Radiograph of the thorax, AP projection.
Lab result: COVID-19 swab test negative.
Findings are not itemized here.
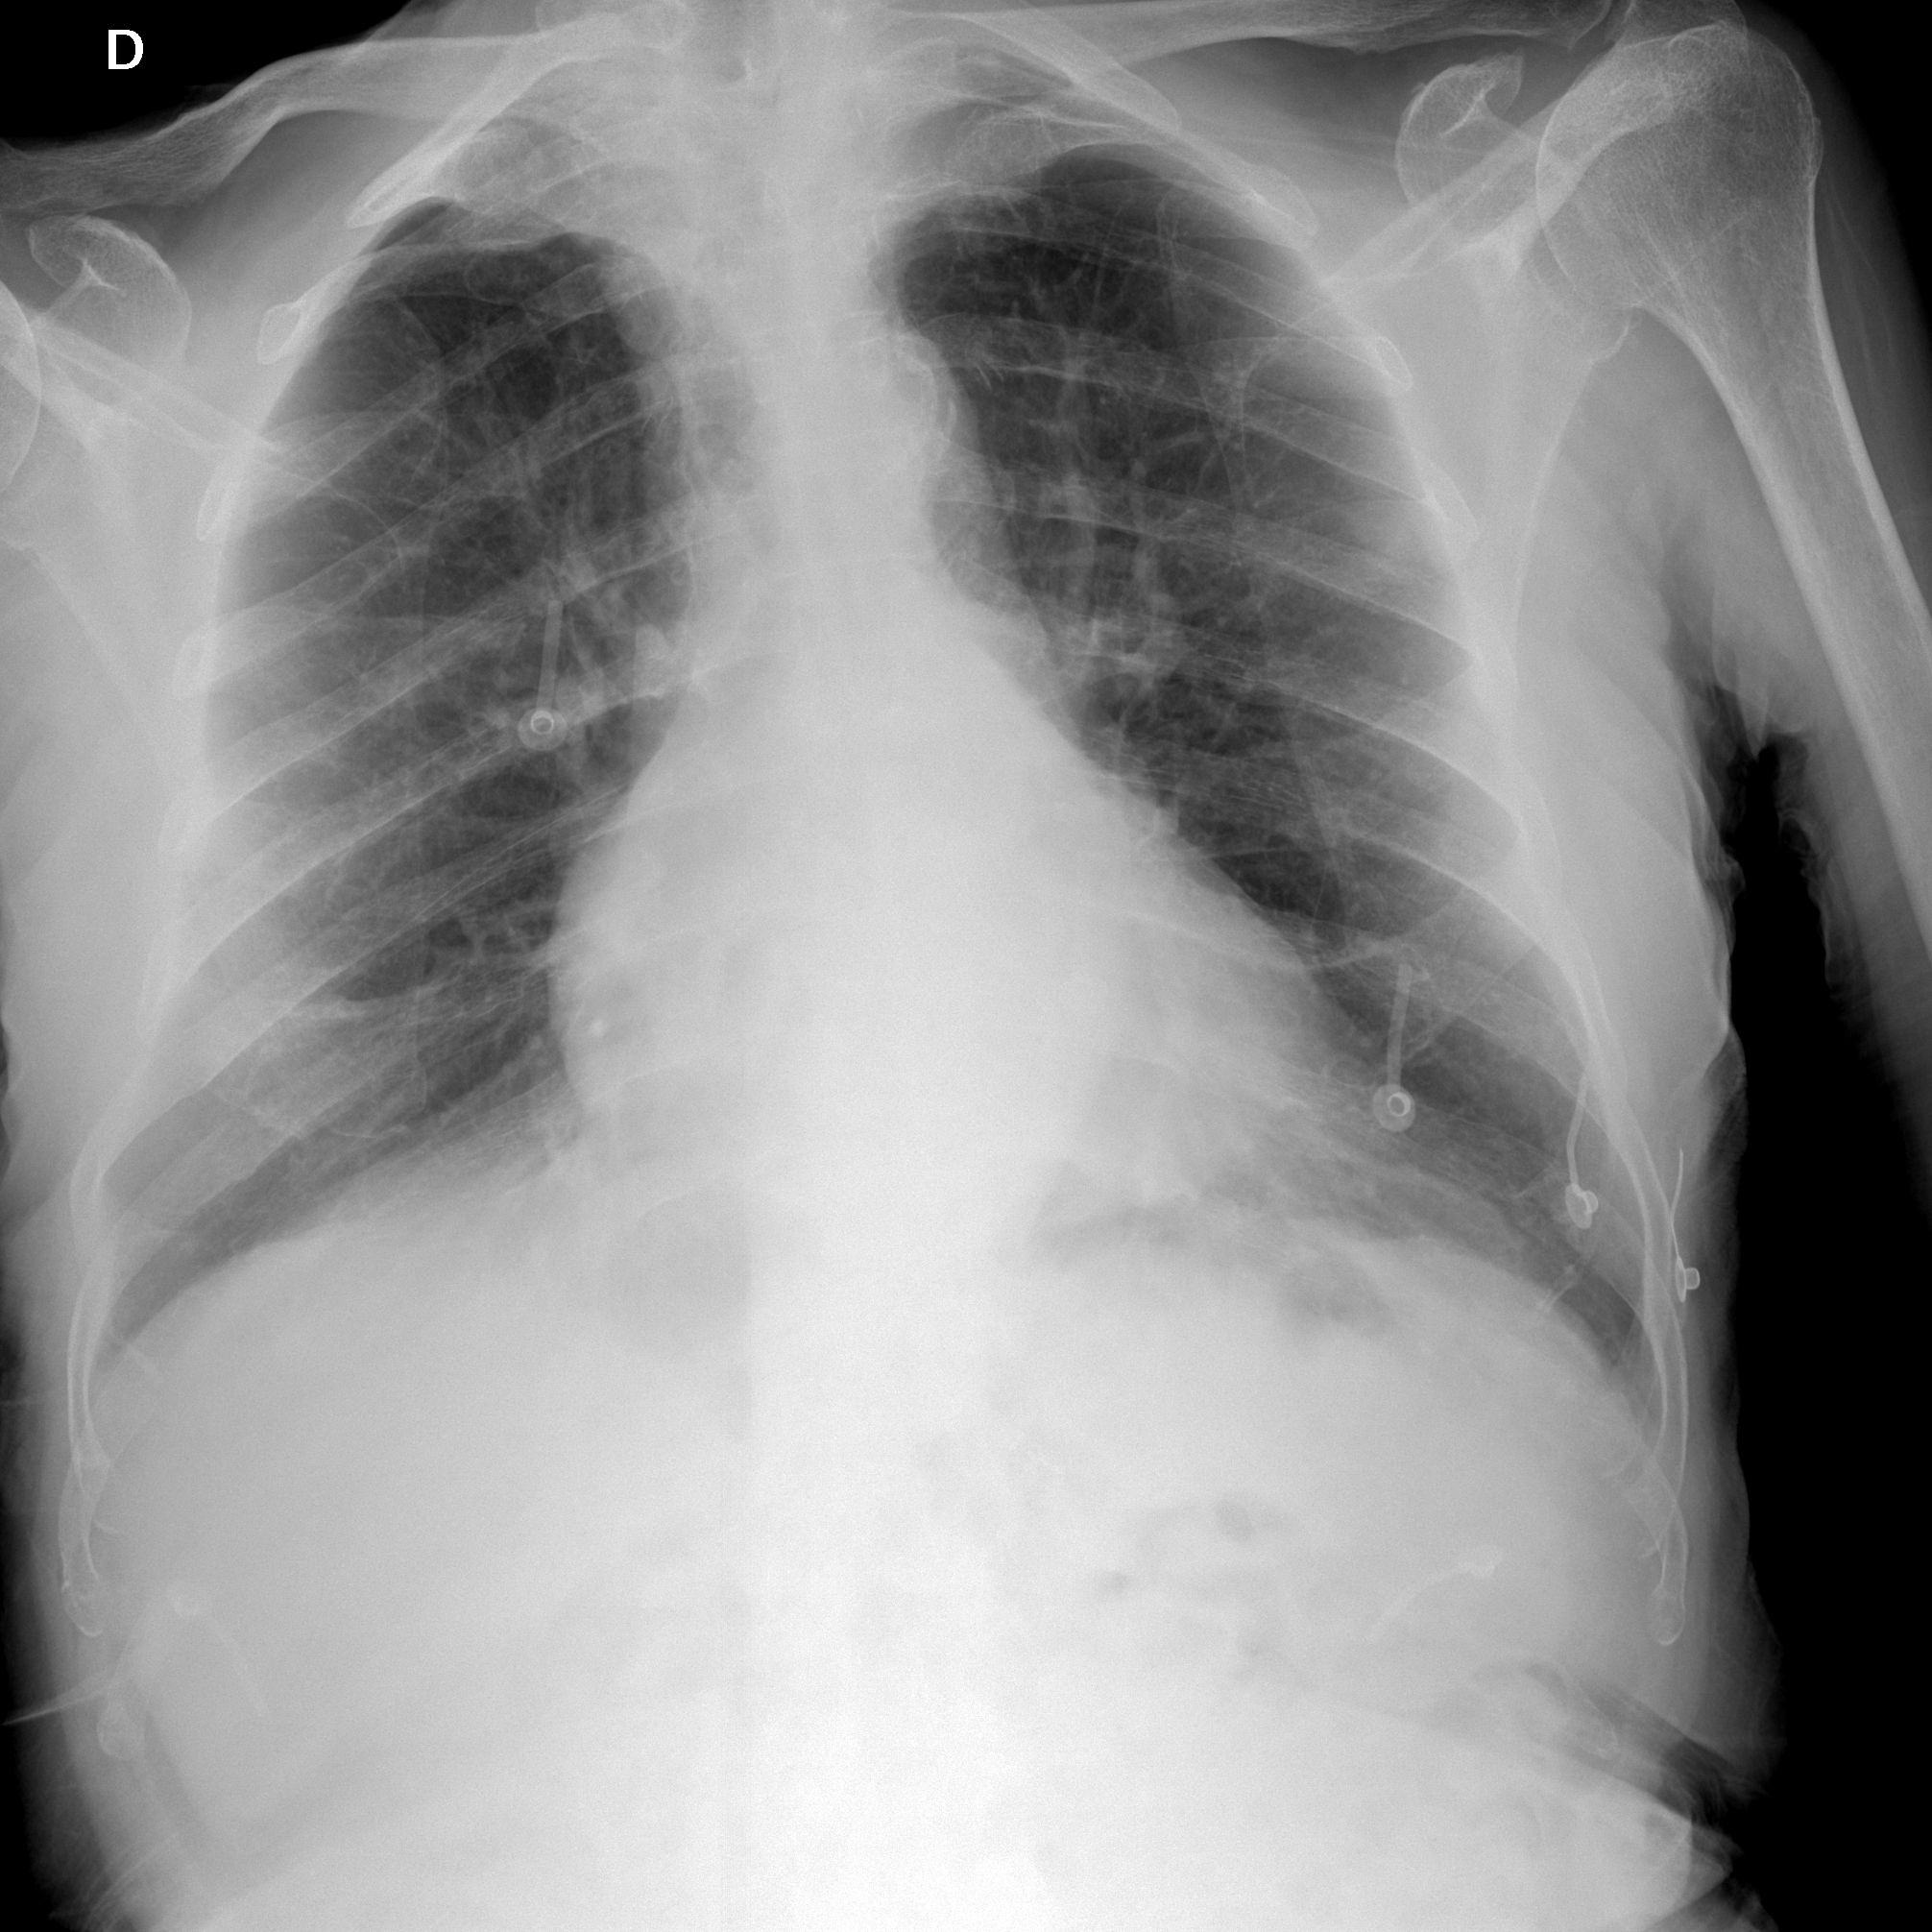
{"finding_label": "no apparent lung pathology"}